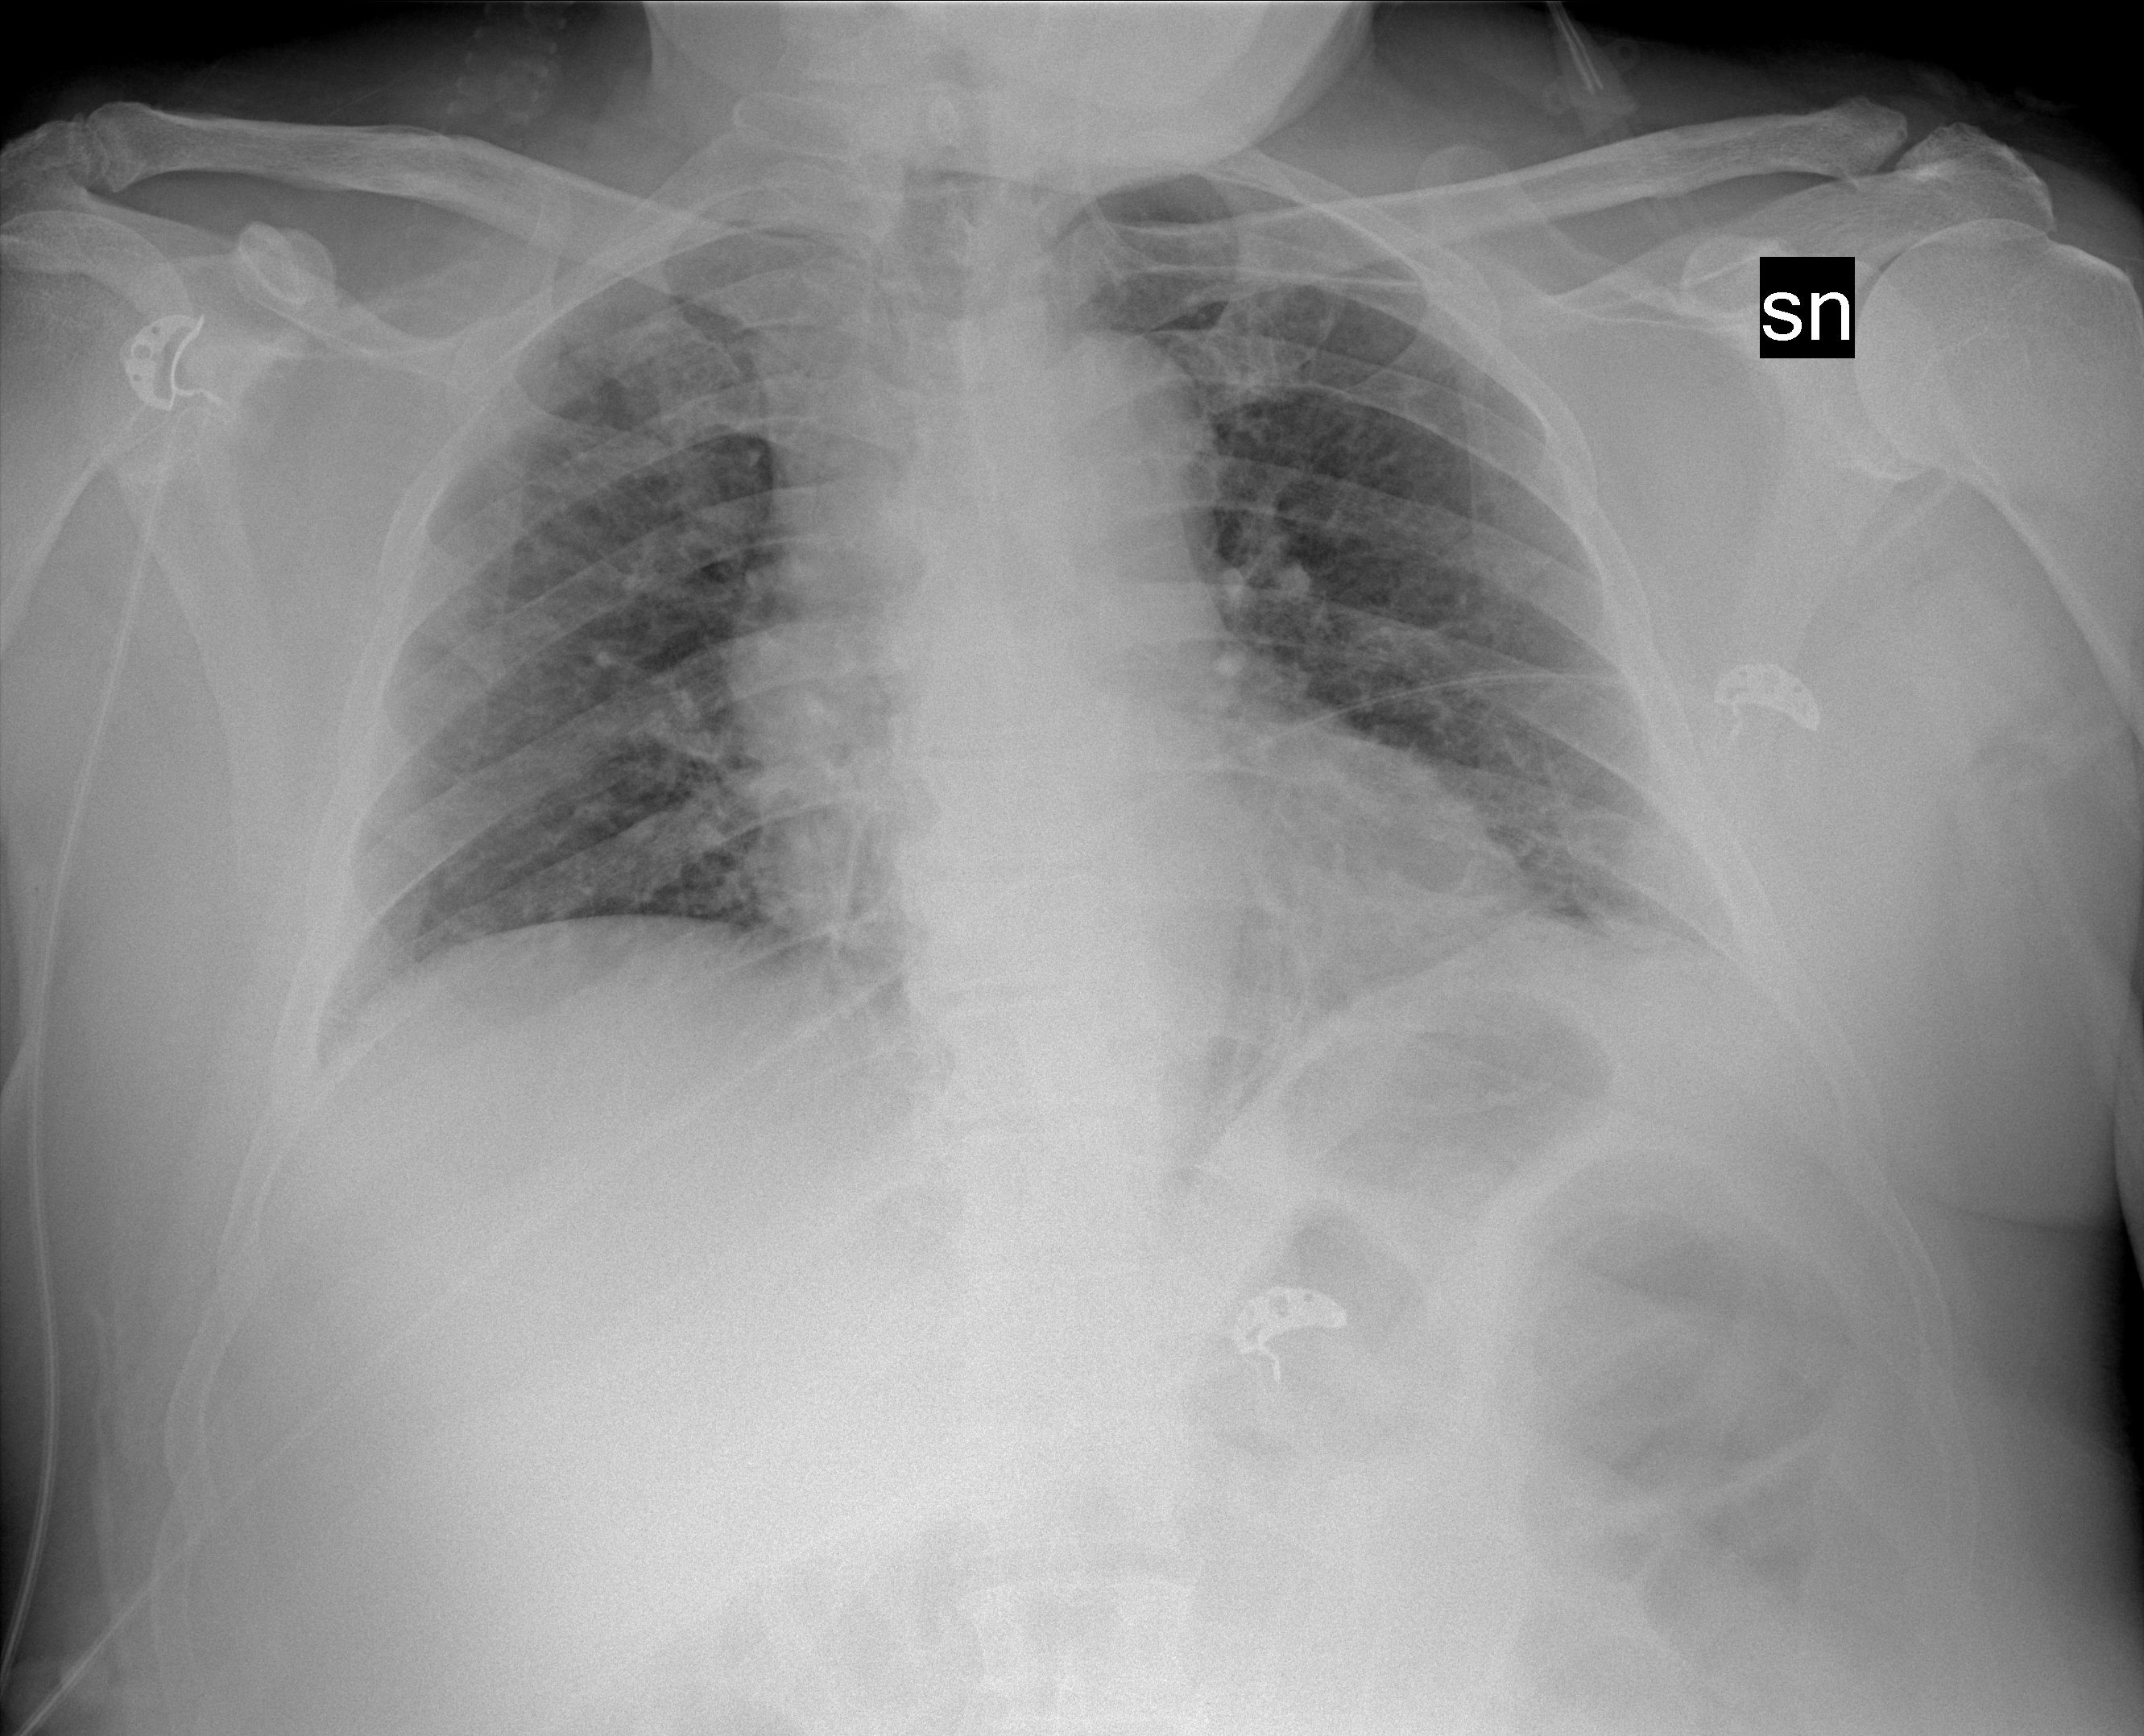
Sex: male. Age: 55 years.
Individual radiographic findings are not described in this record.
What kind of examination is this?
Plain film of the chest, AP (anteroposterior) view.
Laboratory testing of a nasopharyngeal swab was positive for SARS-CoV-2.
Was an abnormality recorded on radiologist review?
Yes. On radiologist review, at least one radiological finding was present.